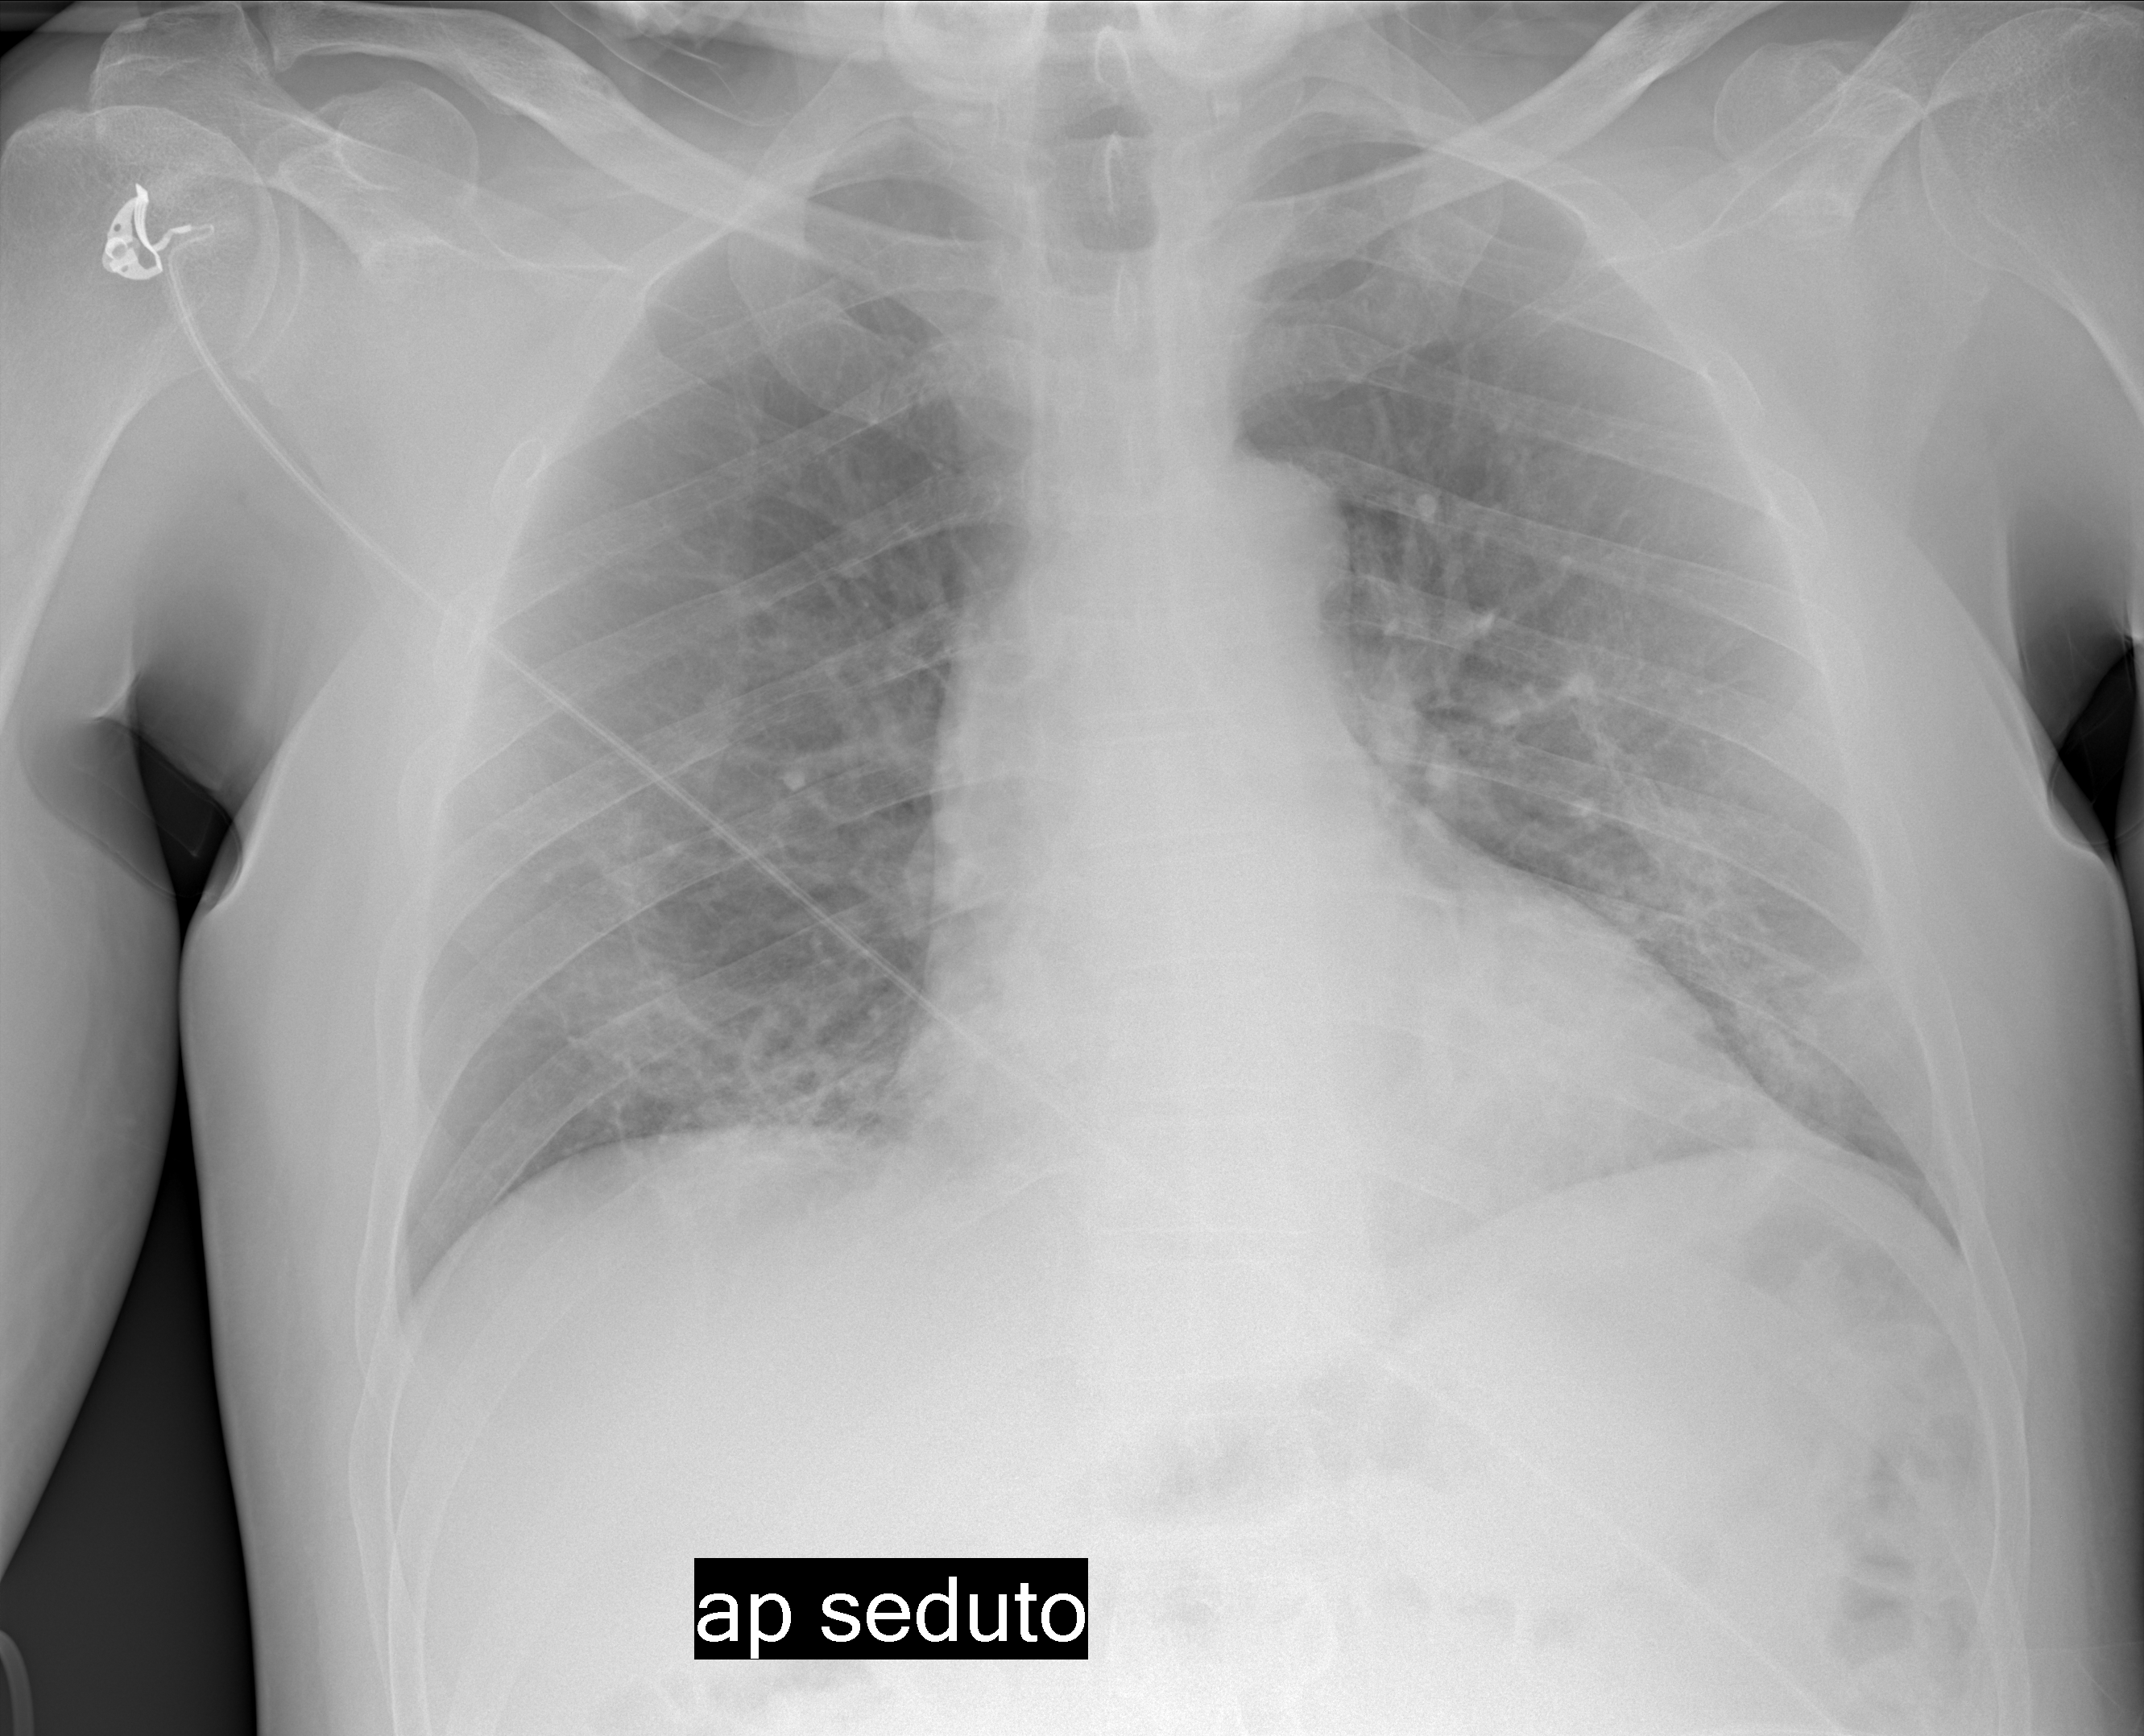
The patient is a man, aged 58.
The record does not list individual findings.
Plain film of the chest, AP view.
LABORATORY (SARS-CoV-2, nasopharyngeal swab):
Positive (virus detected).
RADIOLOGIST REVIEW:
Abnormal finding present.